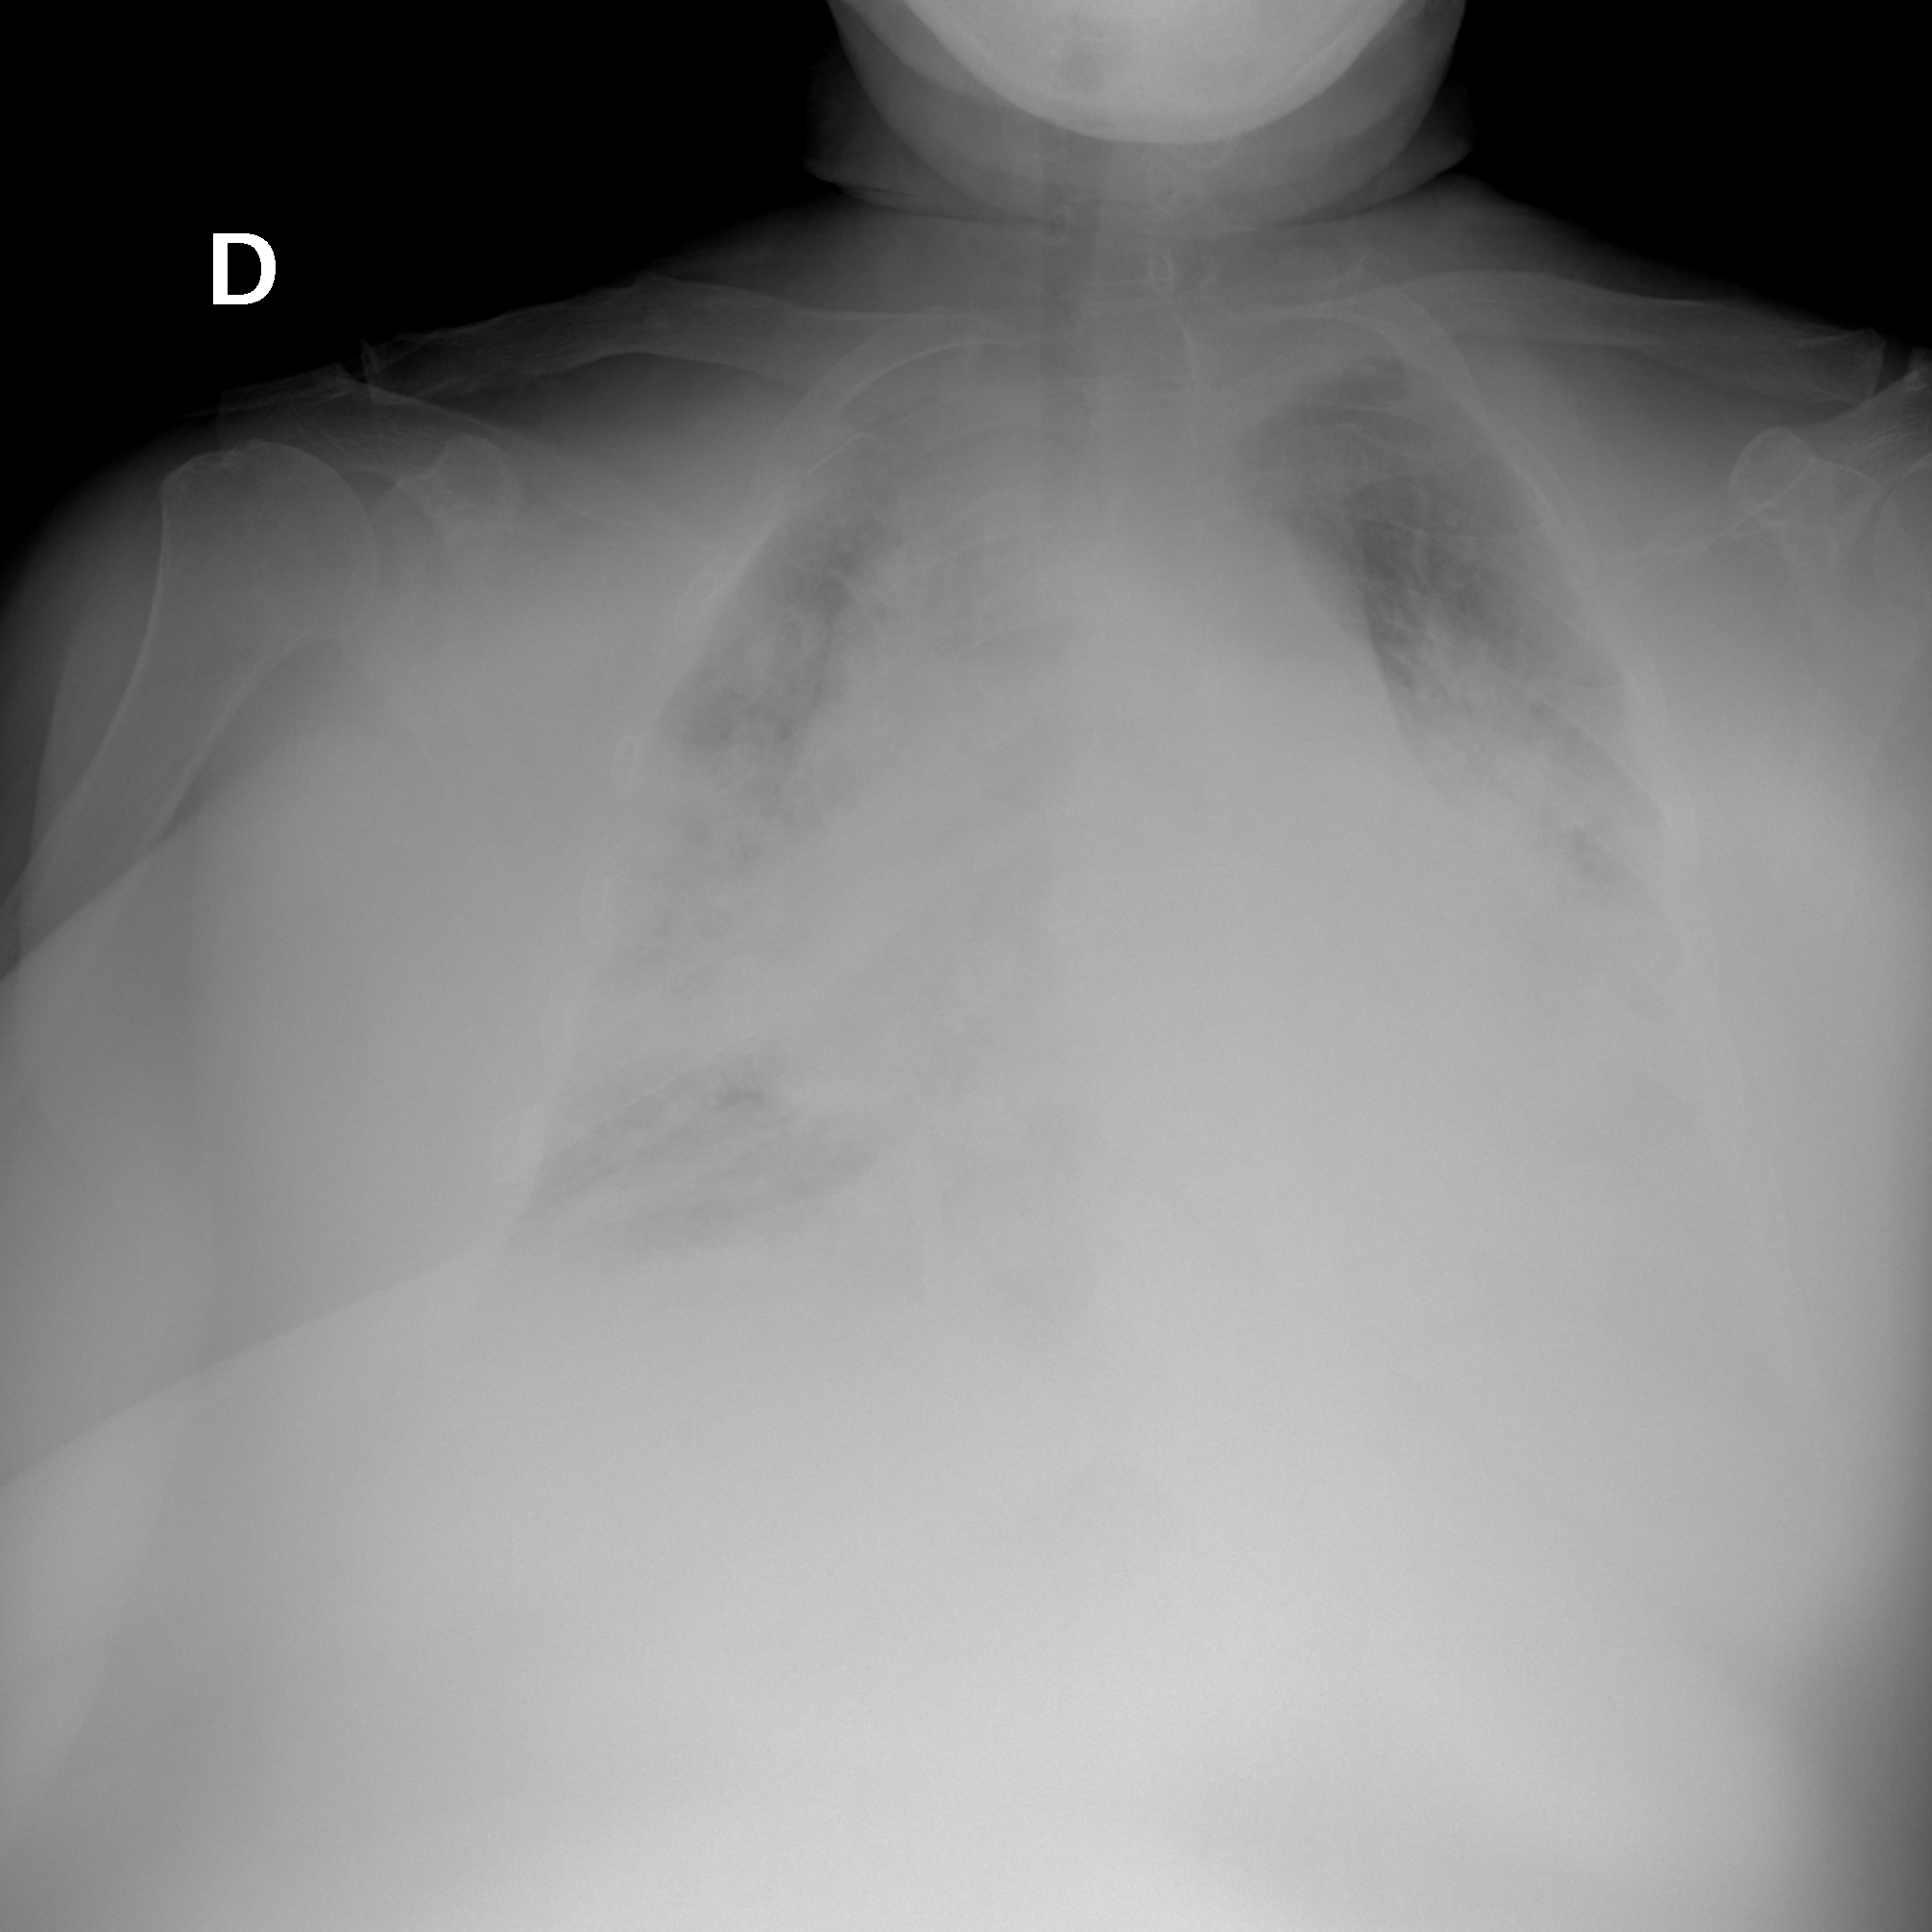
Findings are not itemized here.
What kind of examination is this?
Examination: chest radiograph, single AP (anteroposterior) view.
A nasopharyngeal swab confirmed SARS-CoV-2 infection in this patient.